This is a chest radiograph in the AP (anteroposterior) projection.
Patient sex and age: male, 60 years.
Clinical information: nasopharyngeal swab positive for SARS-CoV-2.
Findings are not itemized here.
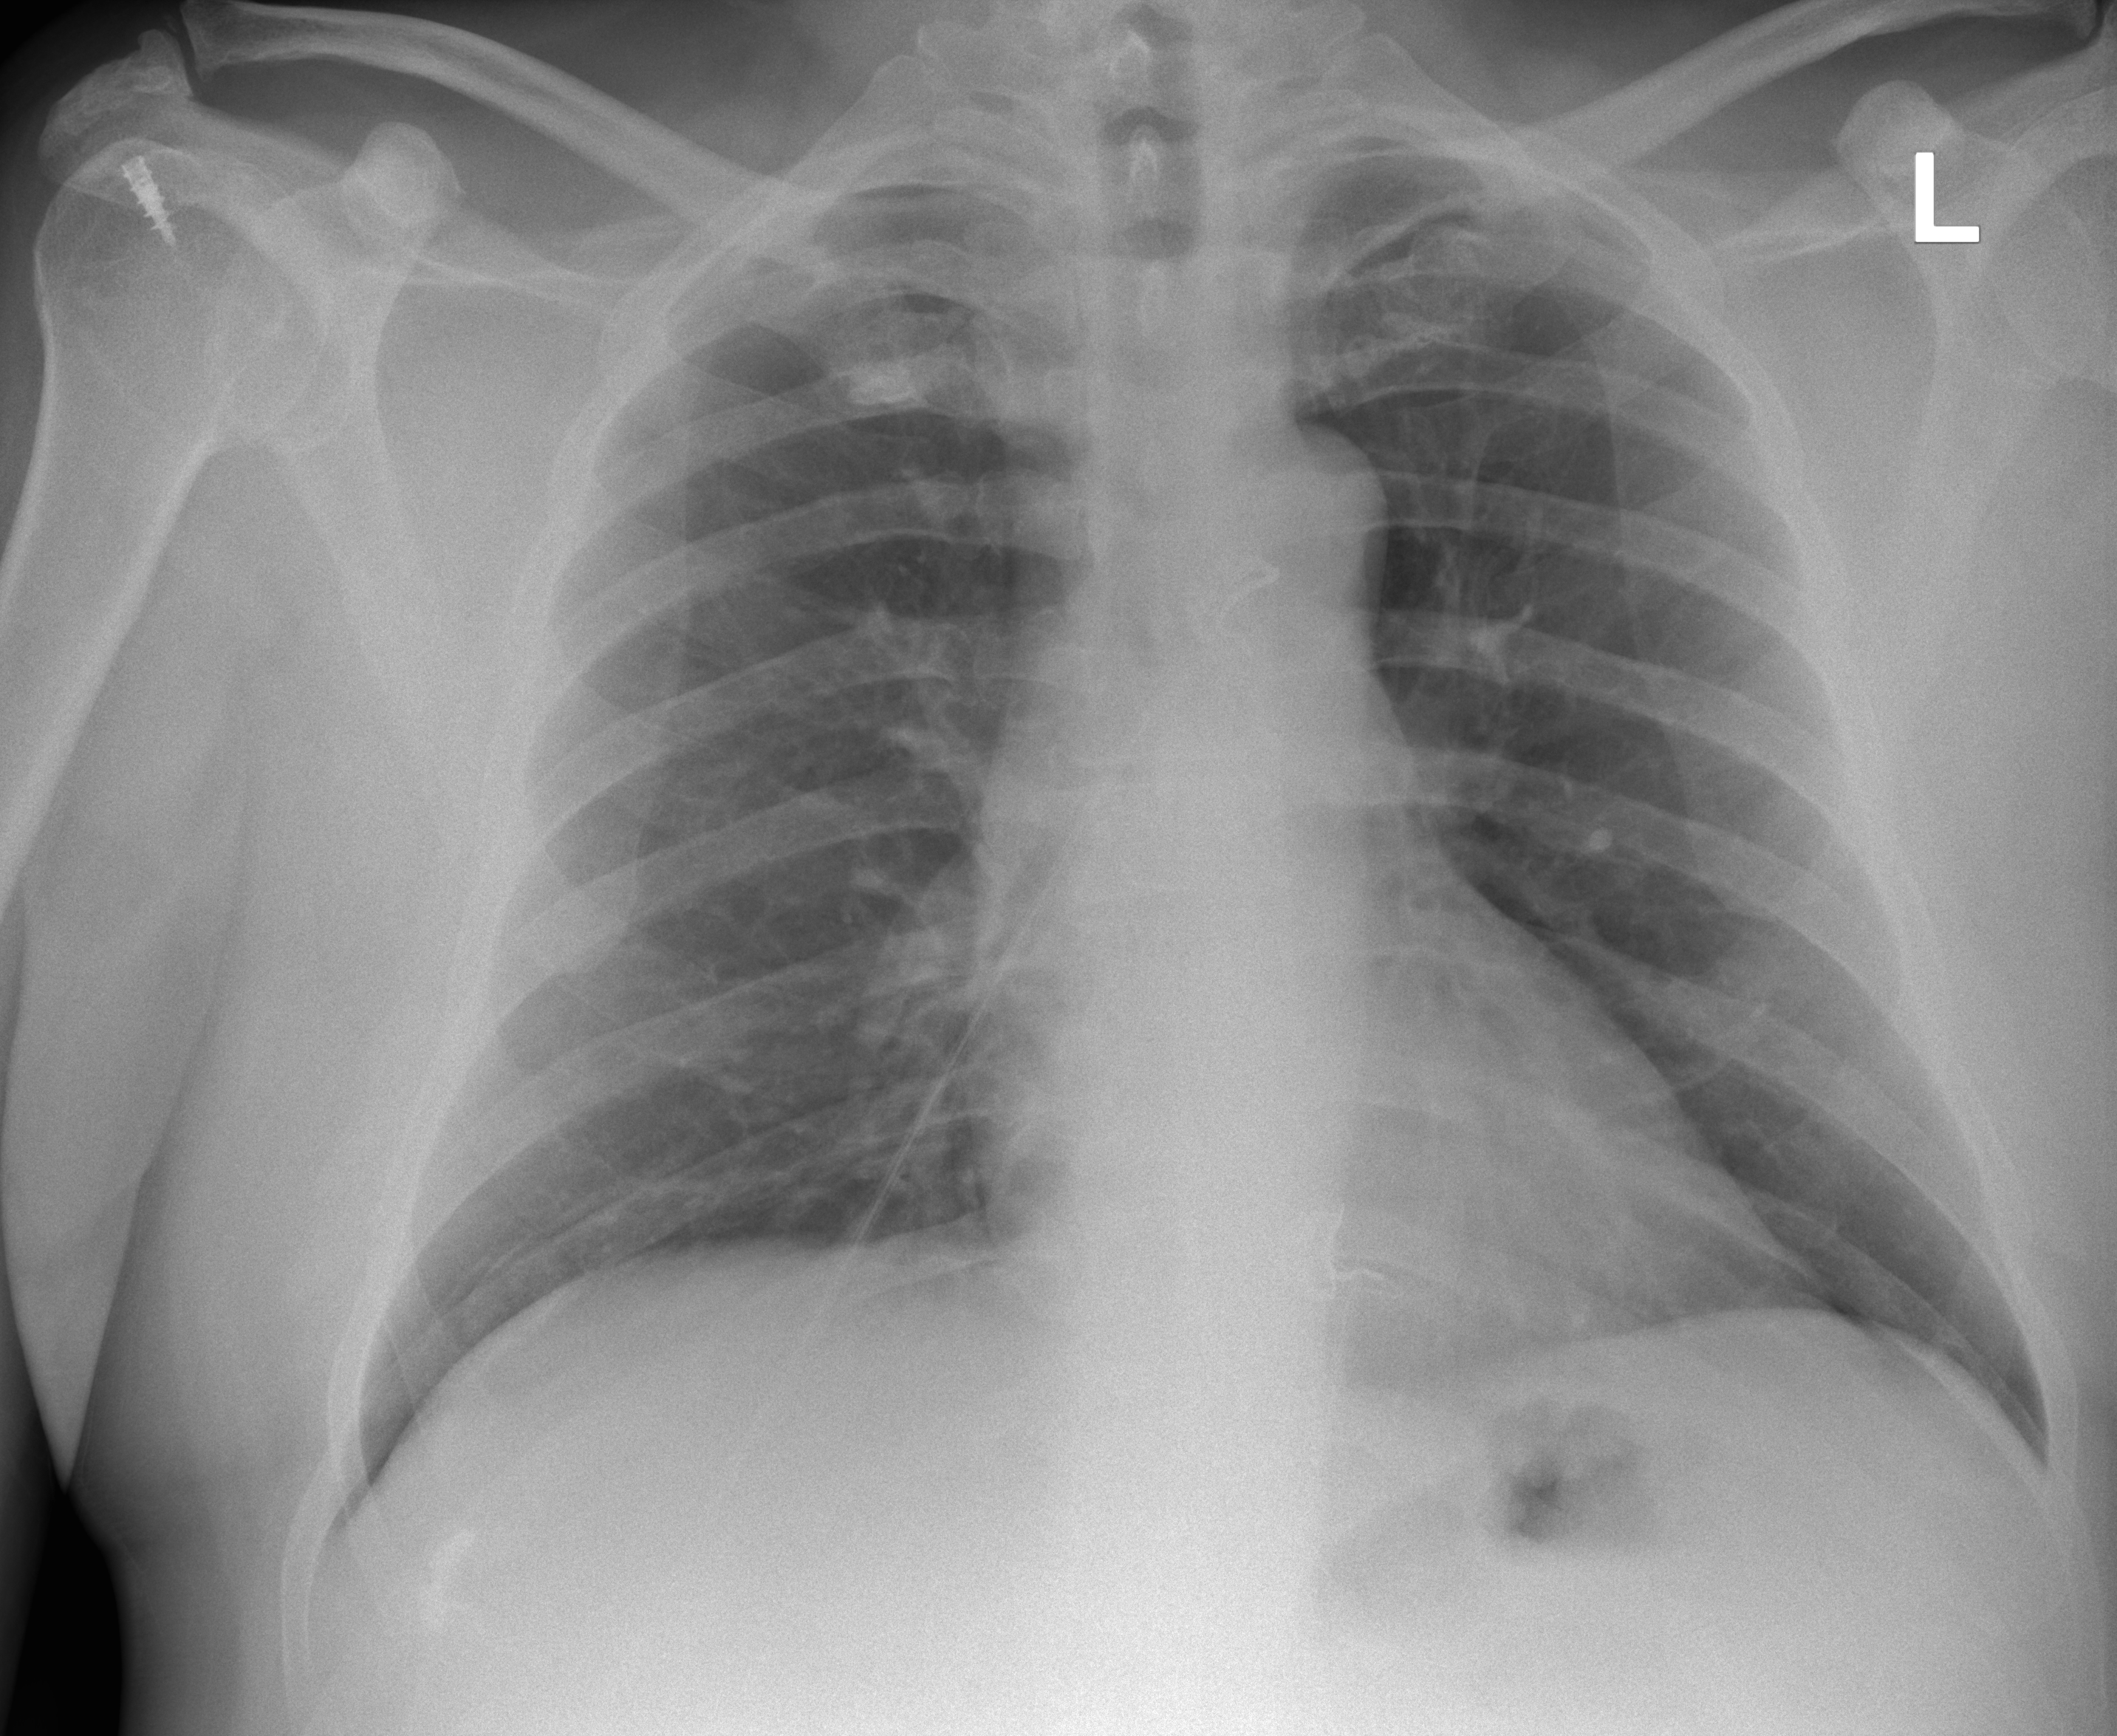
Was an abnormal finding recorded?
Yes. At least one radiological finding was recorded.